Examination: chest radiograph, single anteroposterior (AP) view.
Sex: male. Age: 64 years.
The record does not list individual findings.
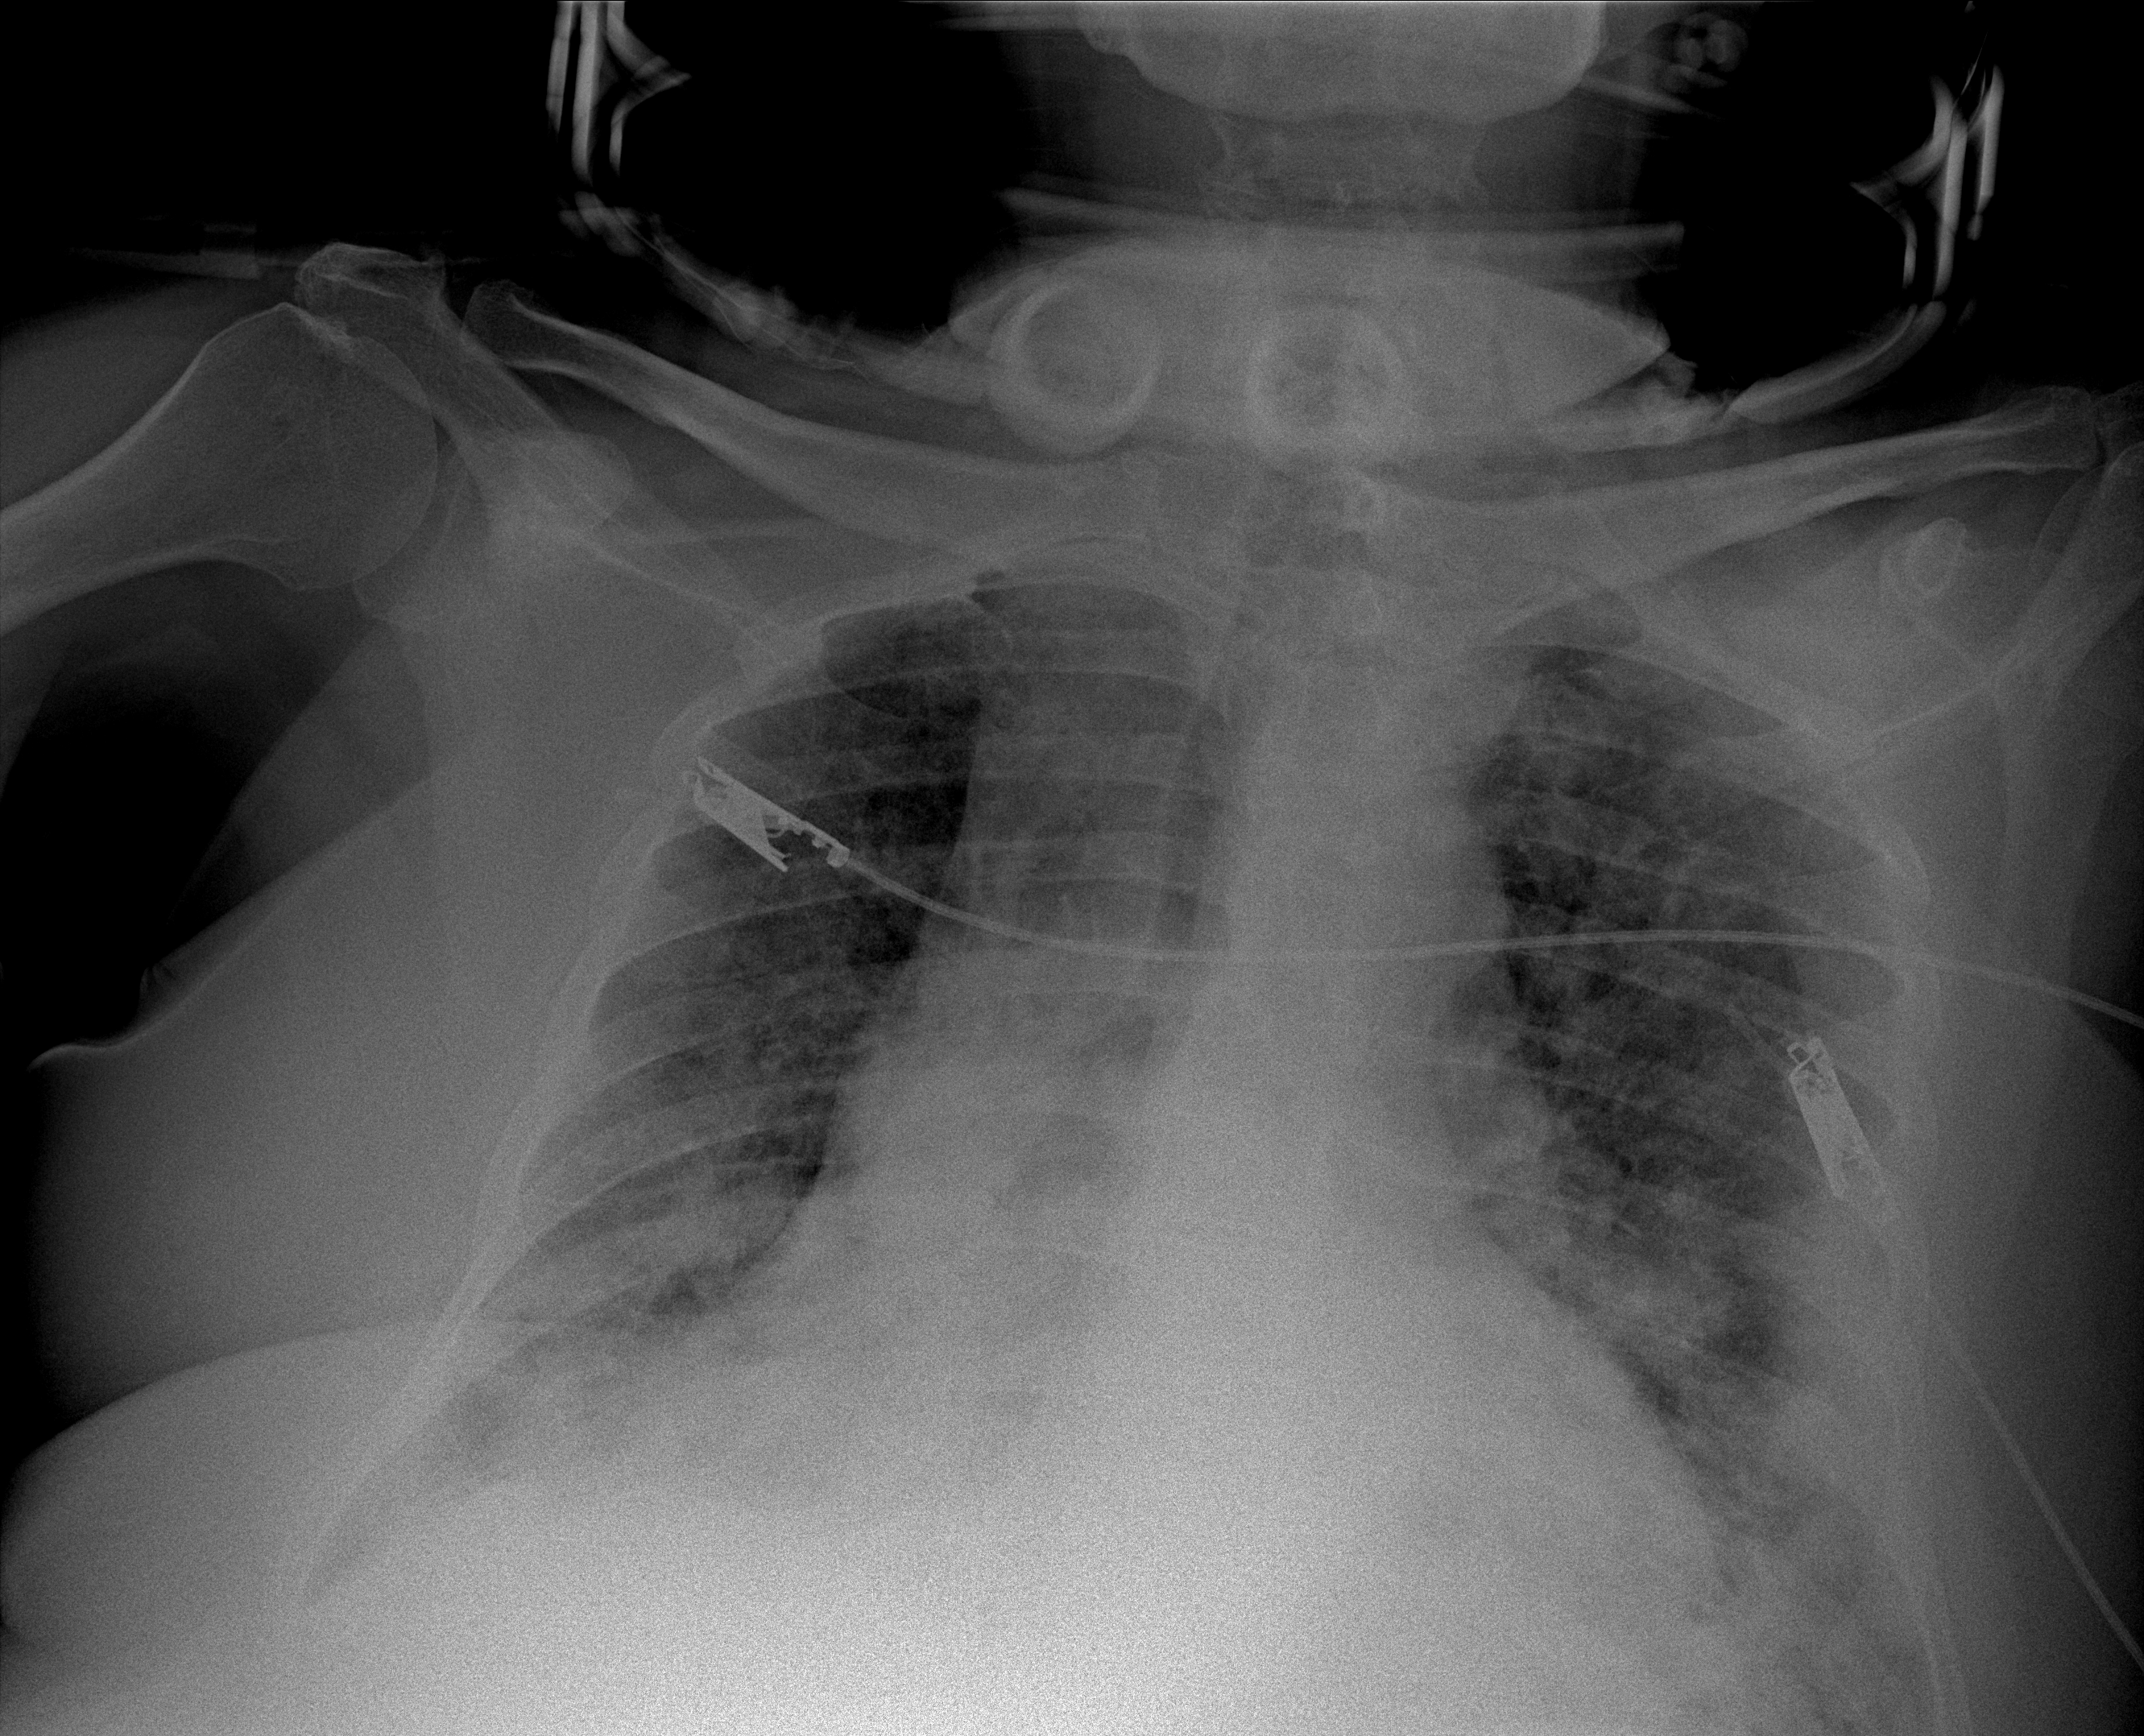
A nasopharyngeal swab confirmed SARS-CoV-2 infection in this patient.
Radiologists recorded an abnormal finding.